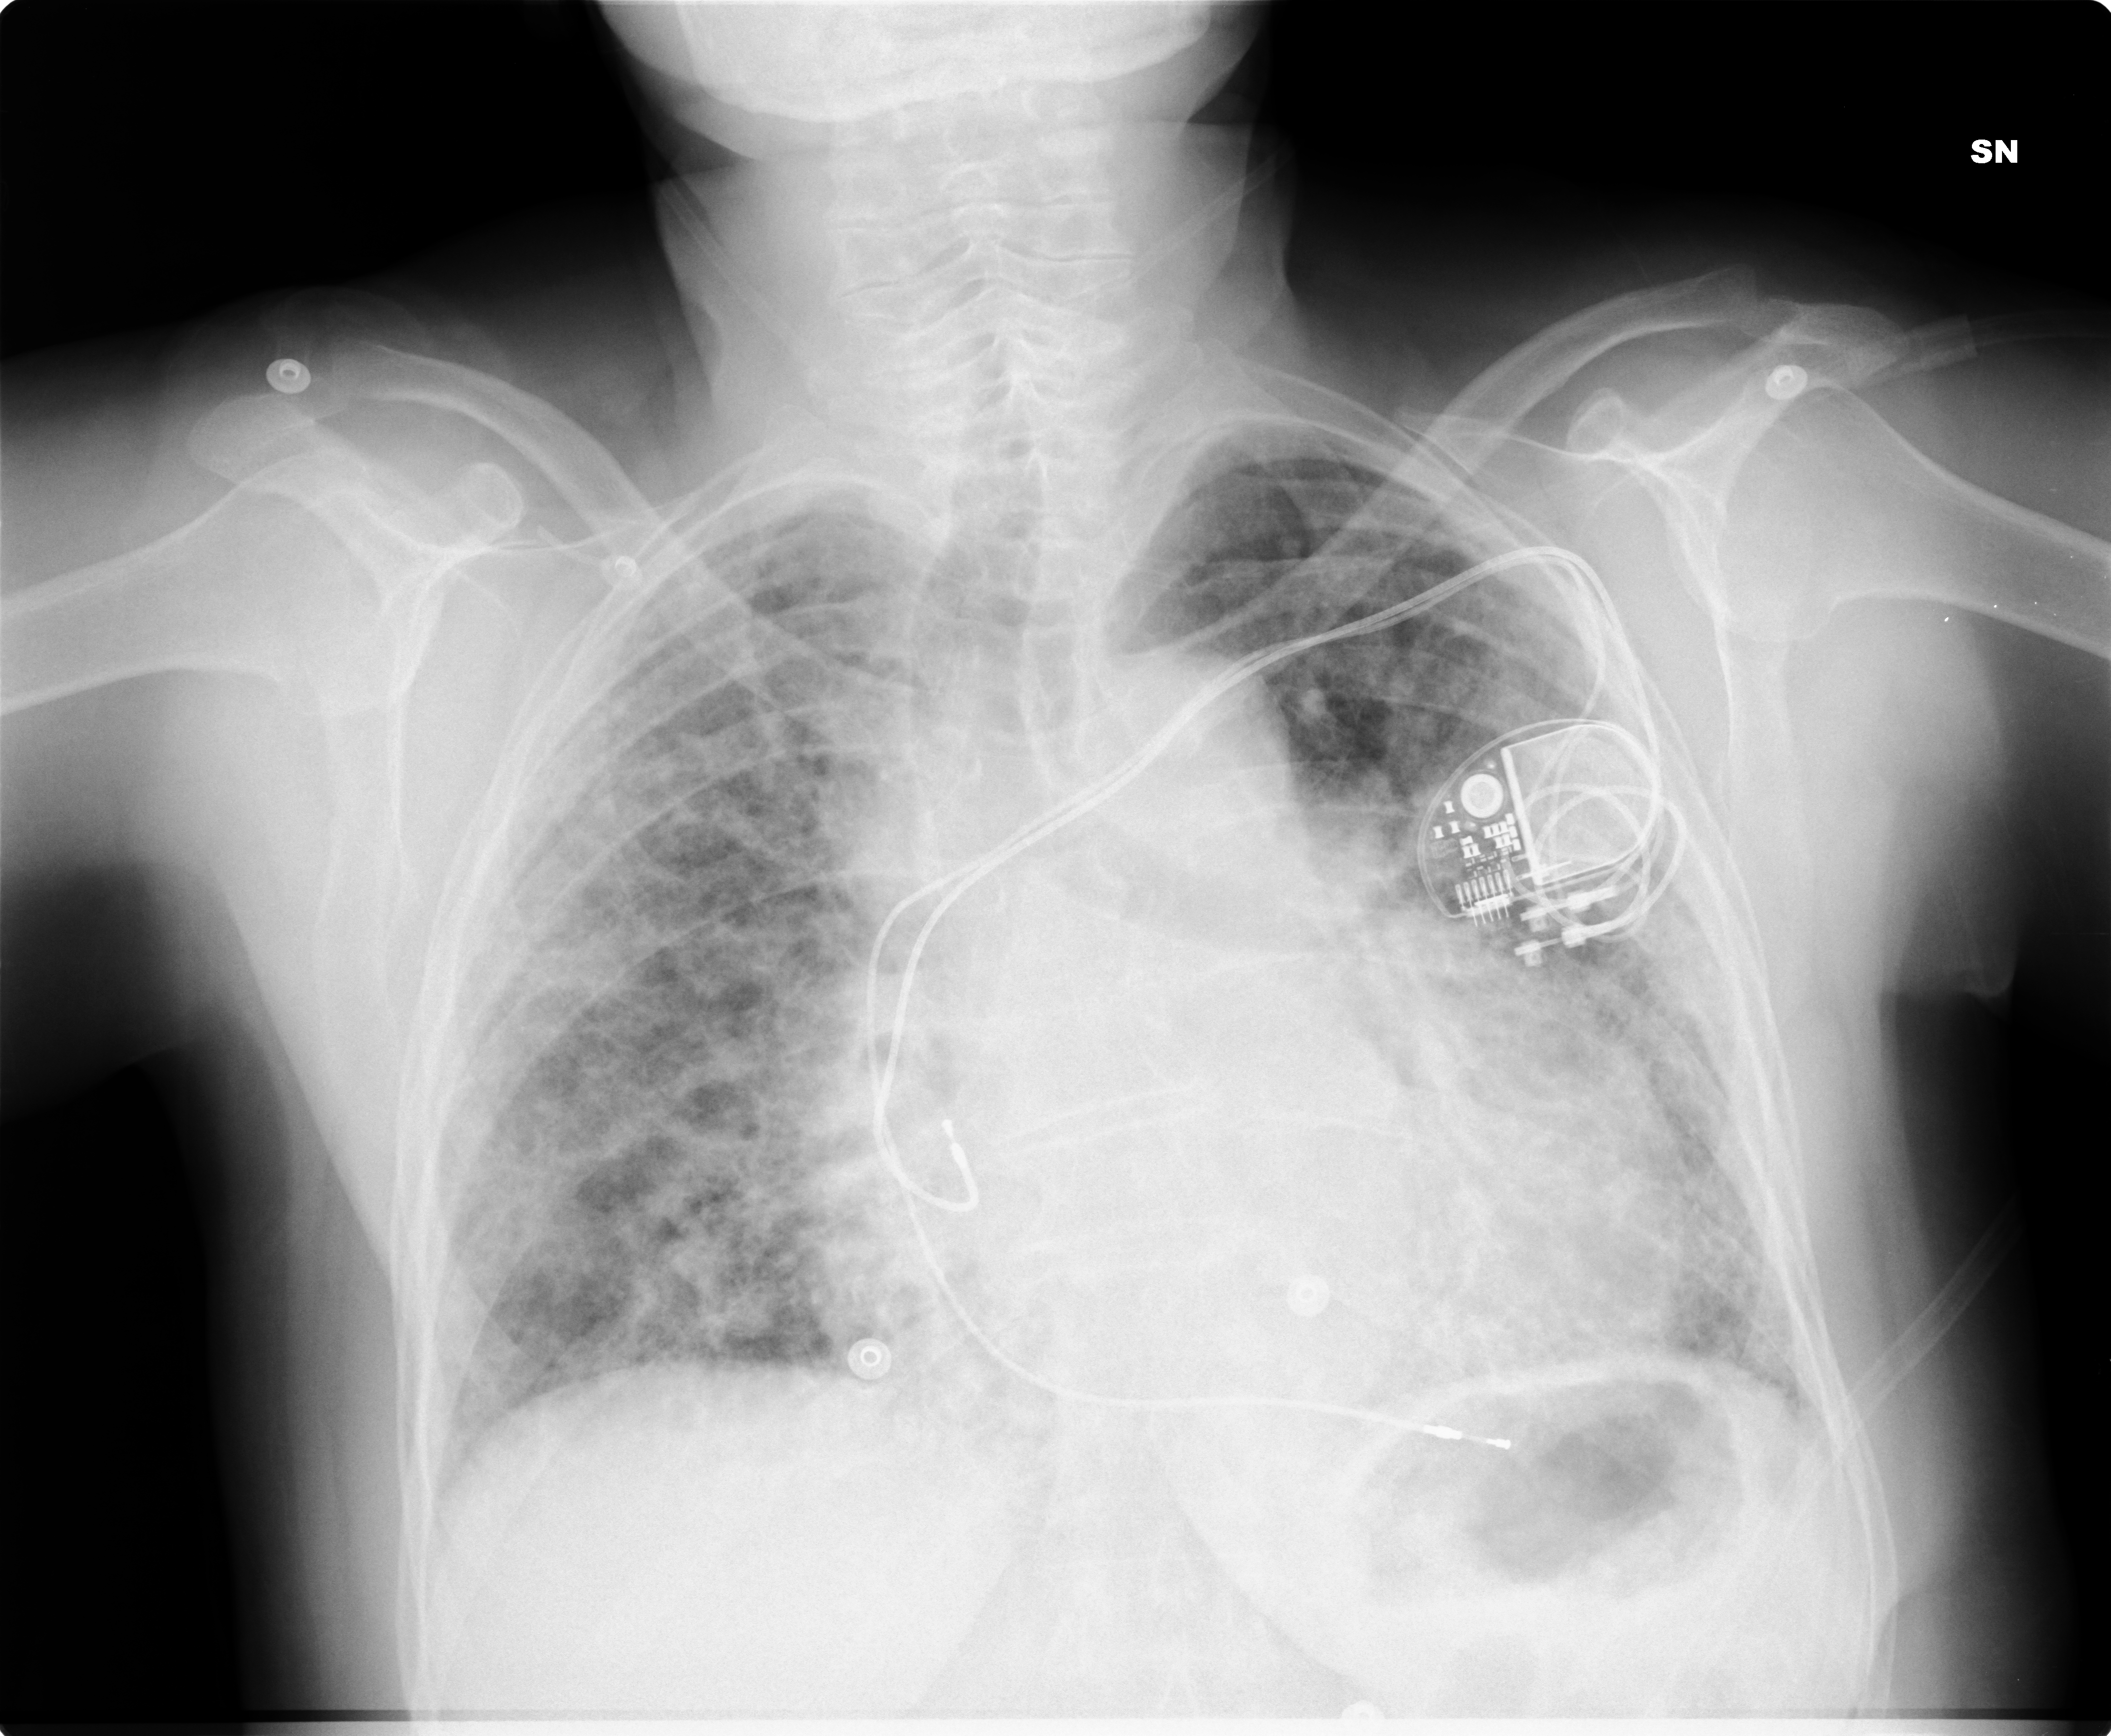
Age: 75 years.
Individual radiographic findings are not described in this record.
Study: chest radiograph
Patient sex: female
SARS-CoV-2 swab result: negative (virus not detected)
Radiologists' label: abnormal finding present